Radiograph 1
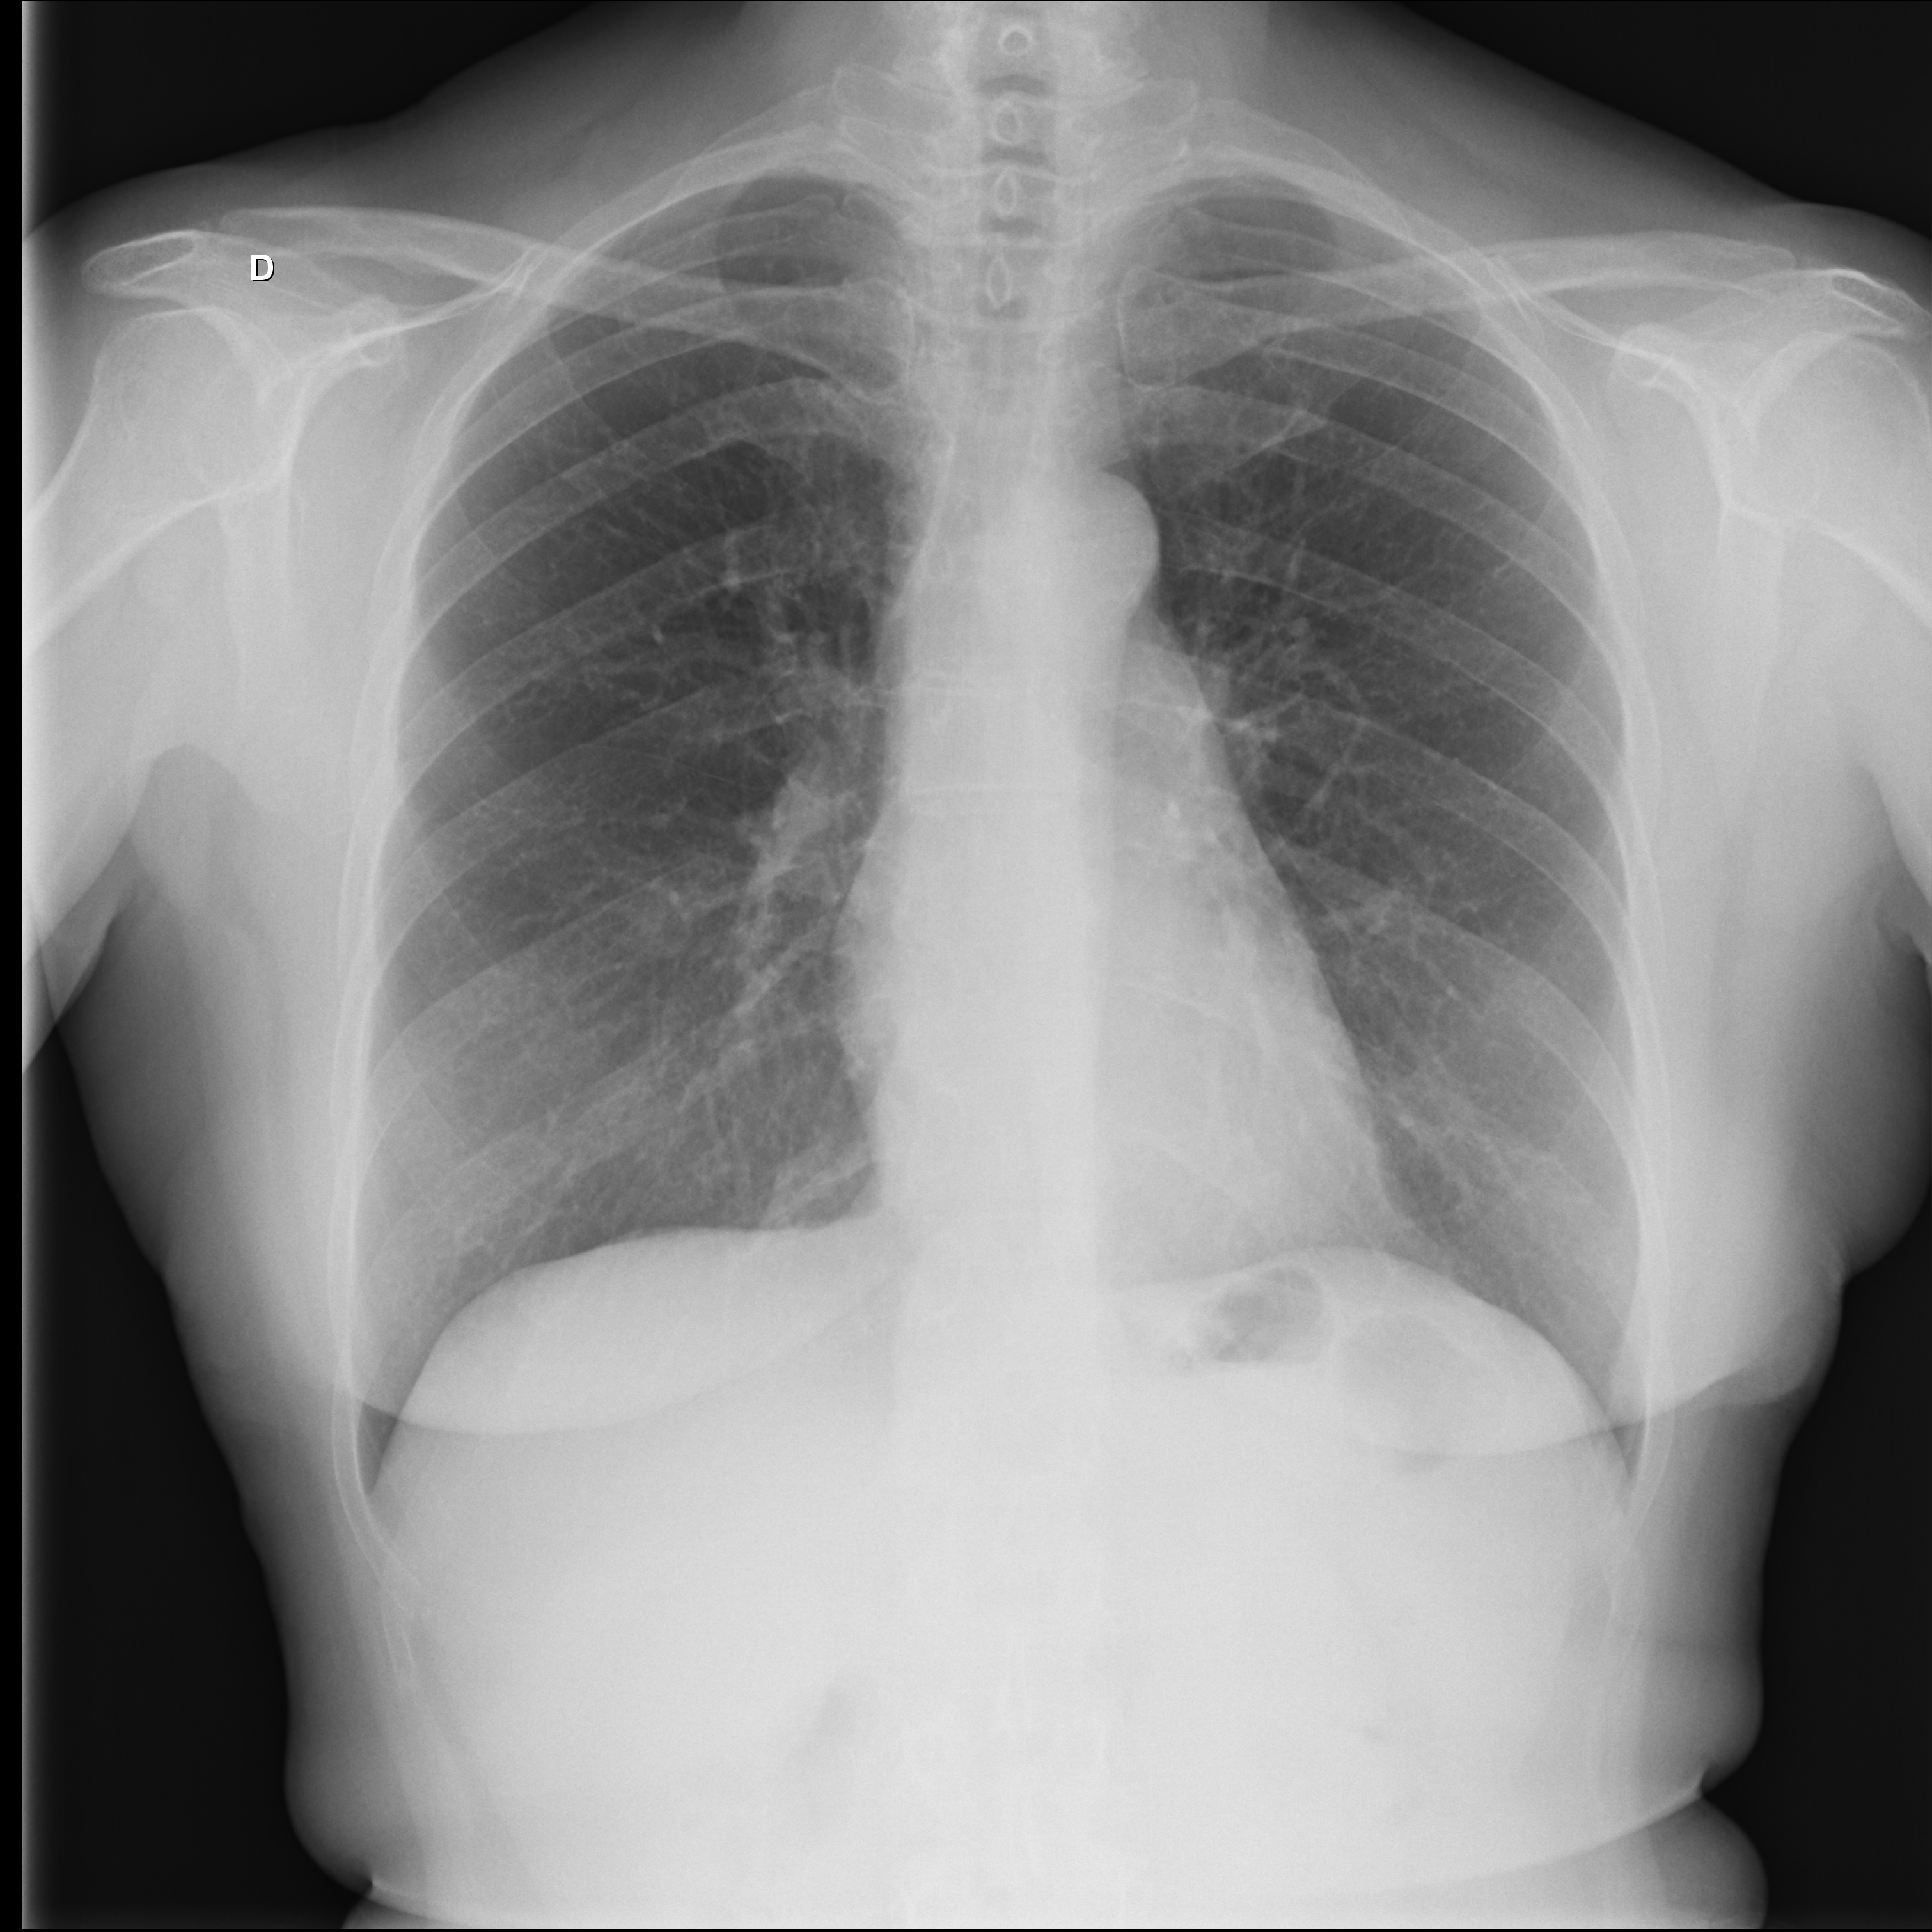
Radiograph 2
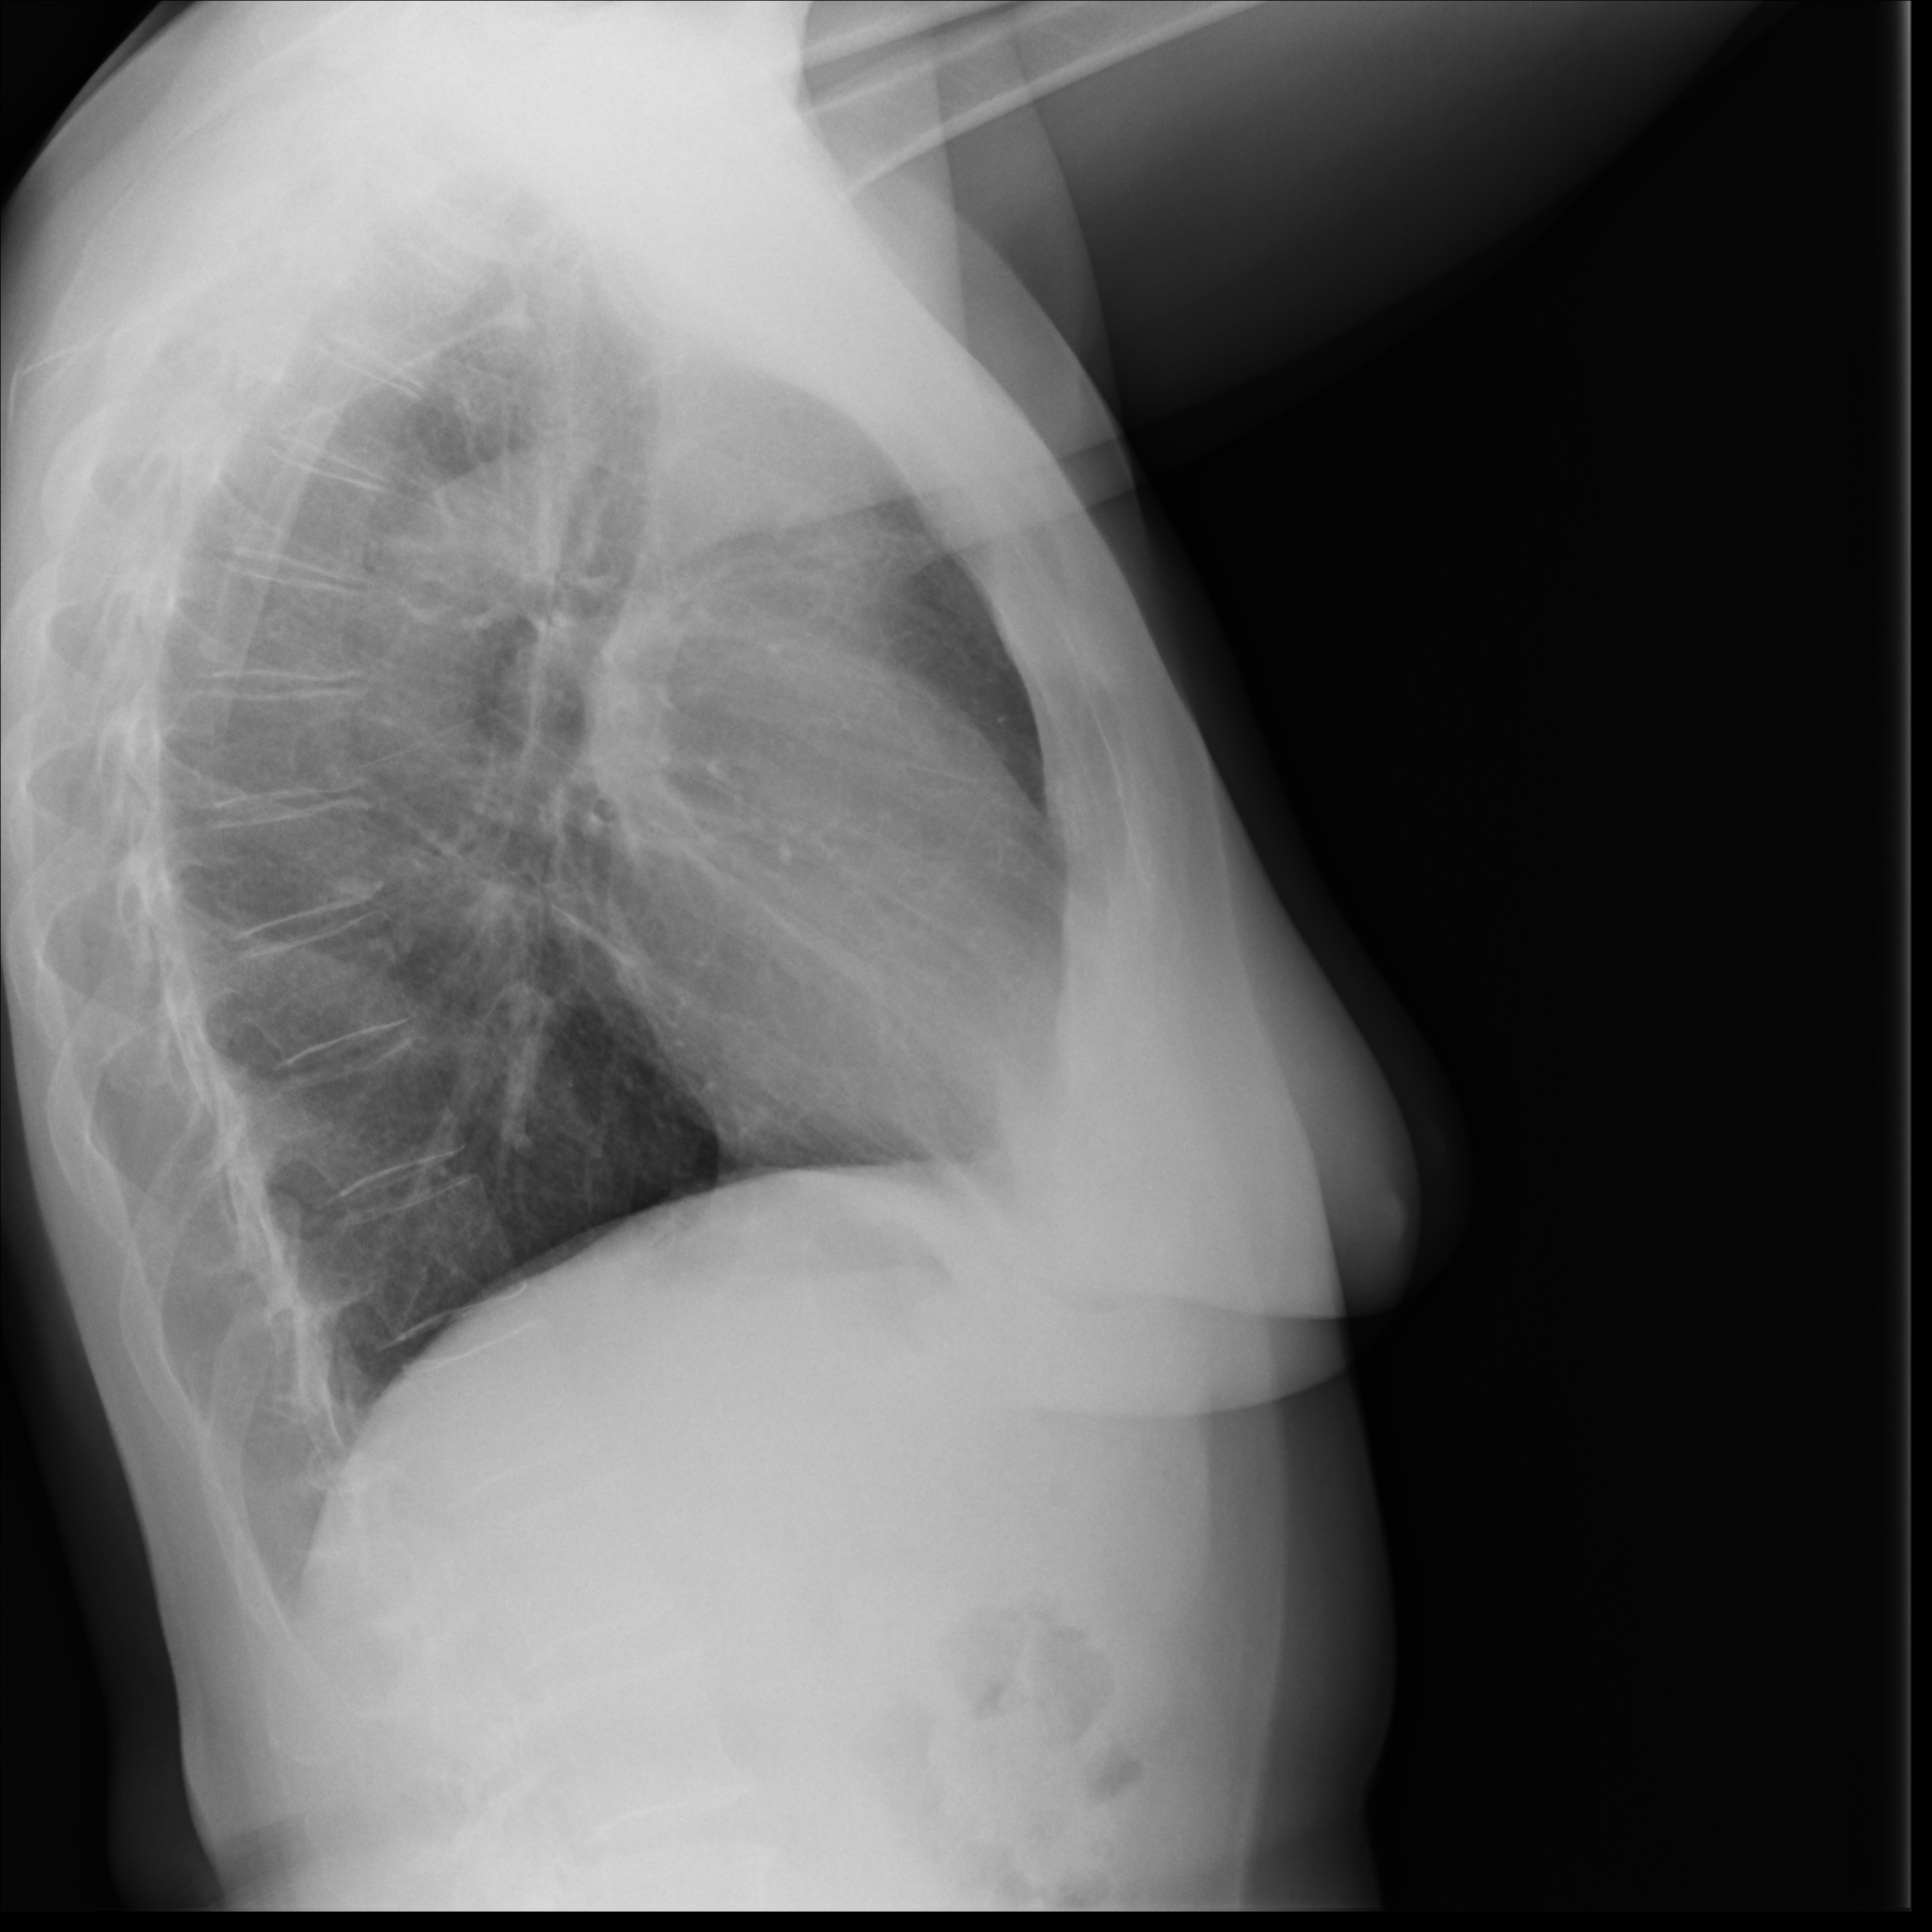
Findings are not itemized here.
Examination: chest X-ray
Projection: PA (Radiograph 1), lateral (Radiograph 2)
COVID-19 swab: negative (virus not detected)
Recorded assessment: no apparent lung pathology